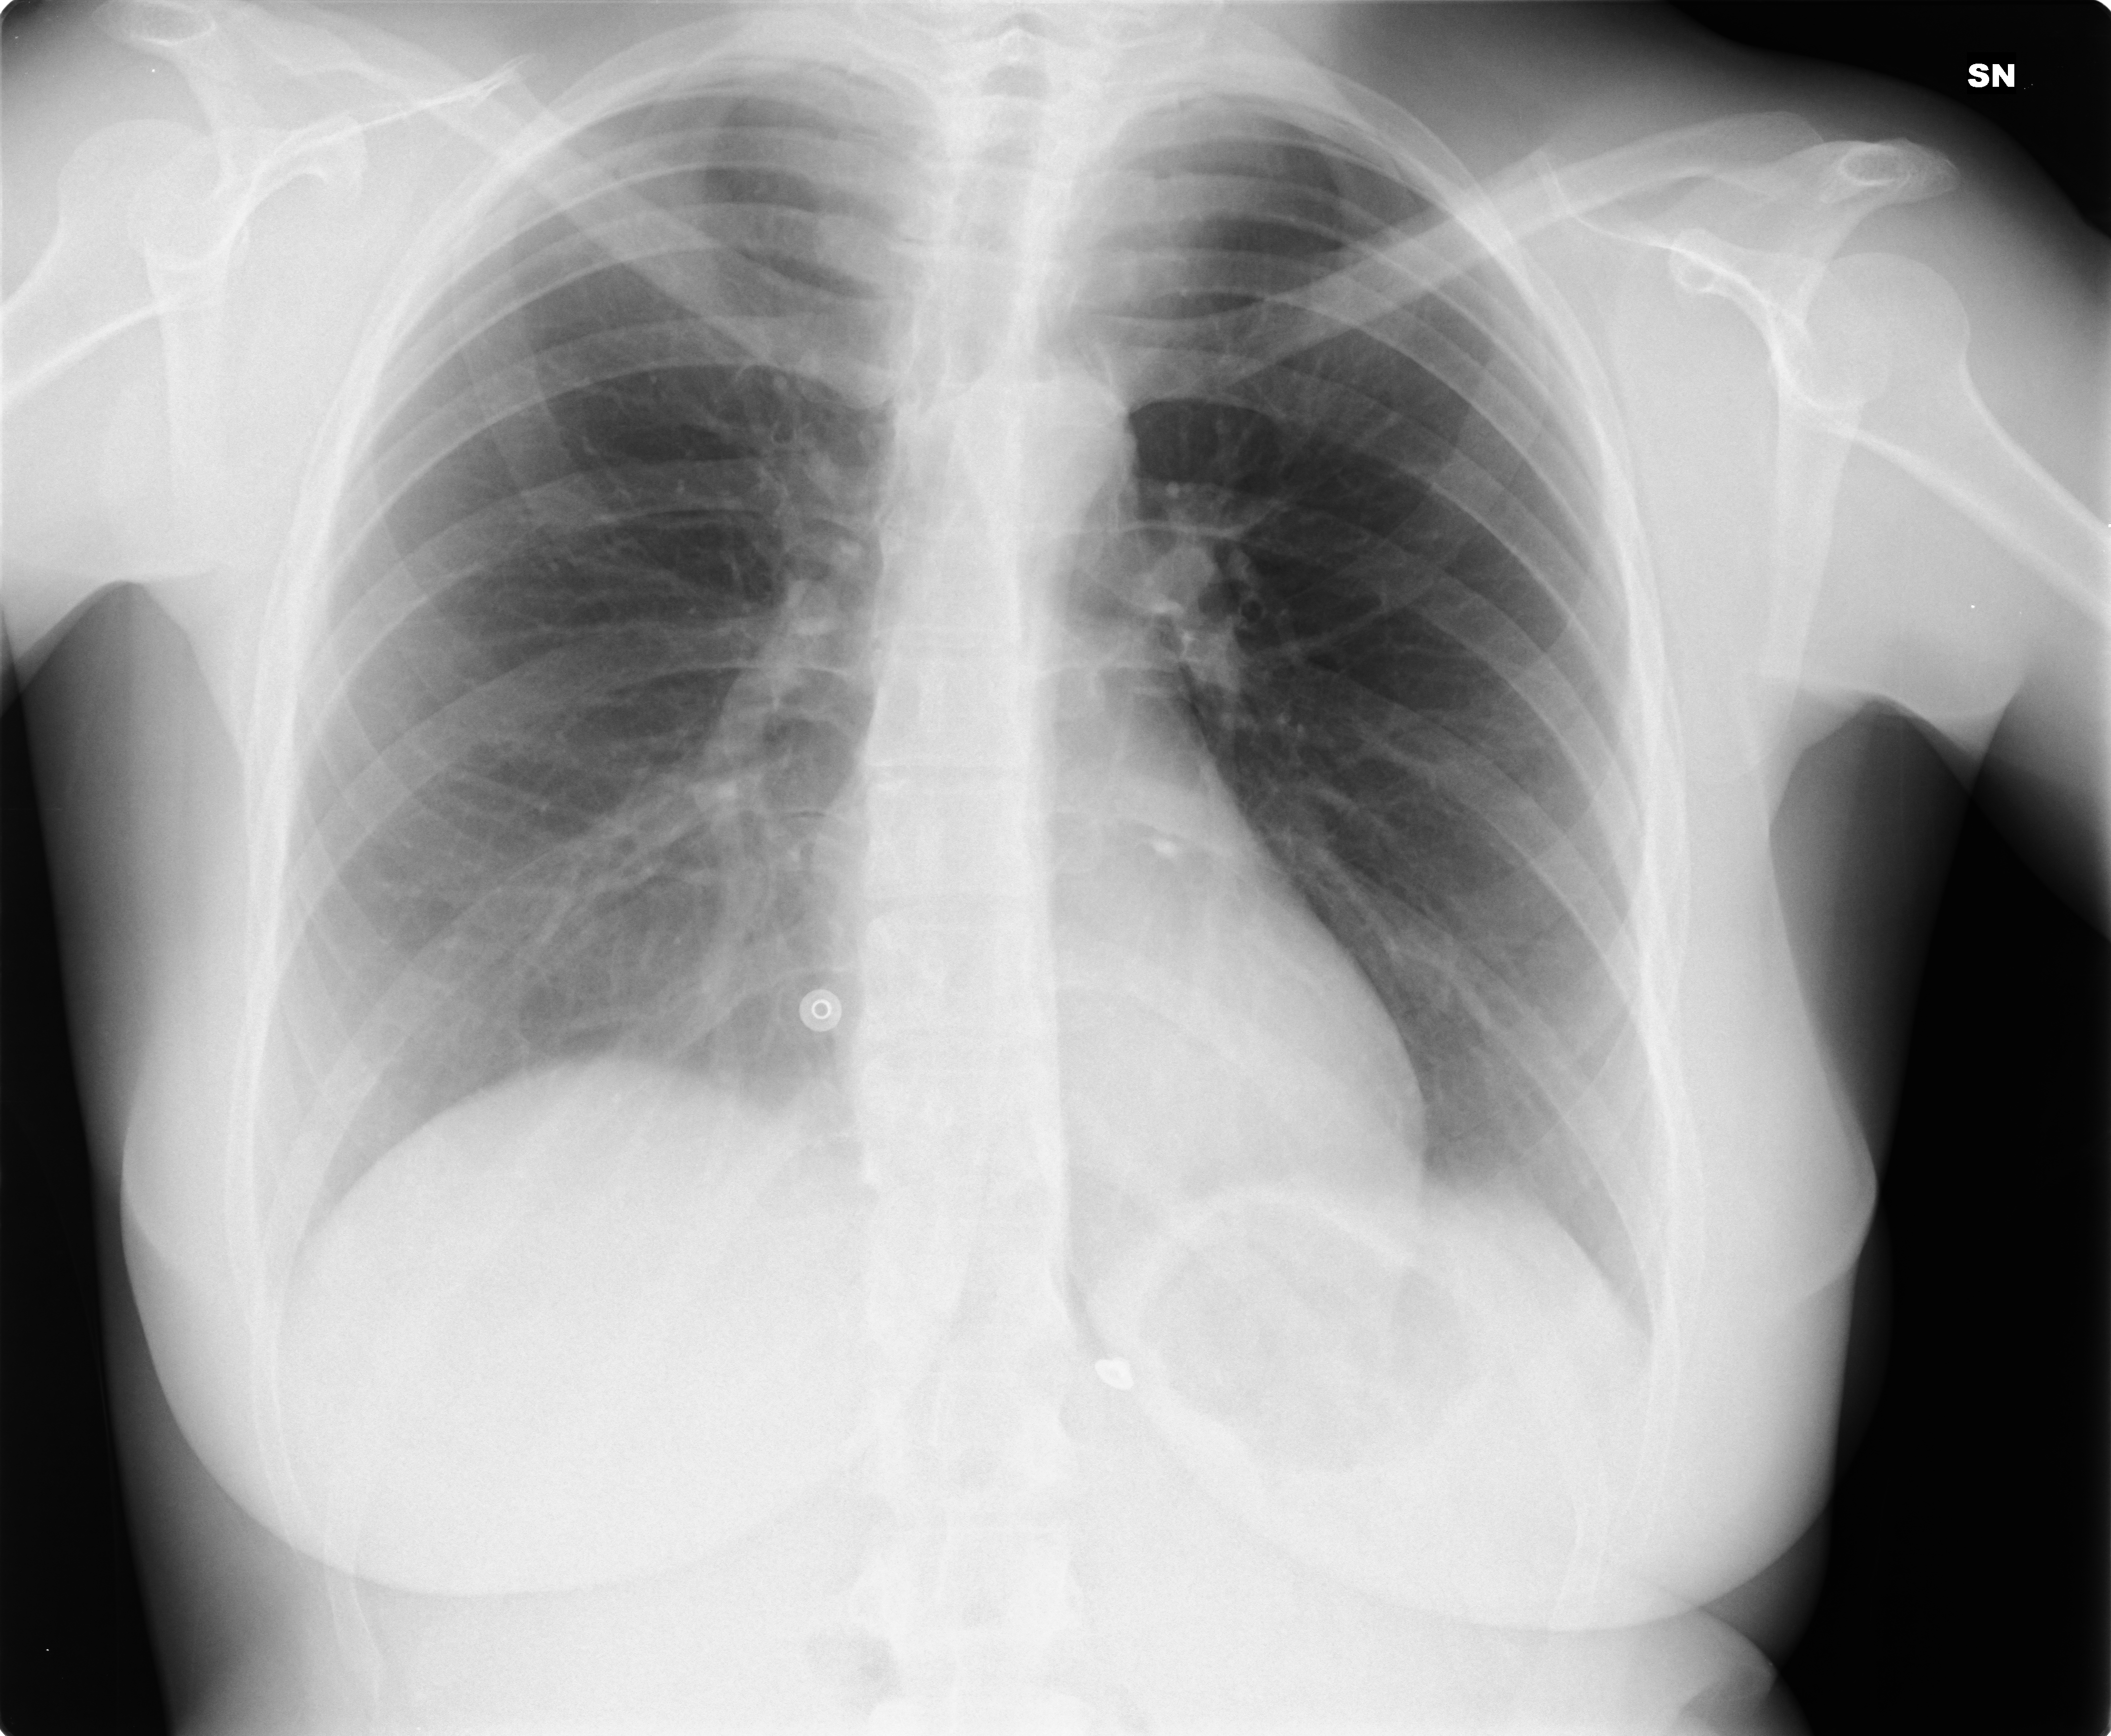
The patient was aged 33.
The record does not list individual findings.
Examination: CXR
Sex: female
Radiologist review: radiological finding recorded
COVID-19 swab: positive (virus detected)